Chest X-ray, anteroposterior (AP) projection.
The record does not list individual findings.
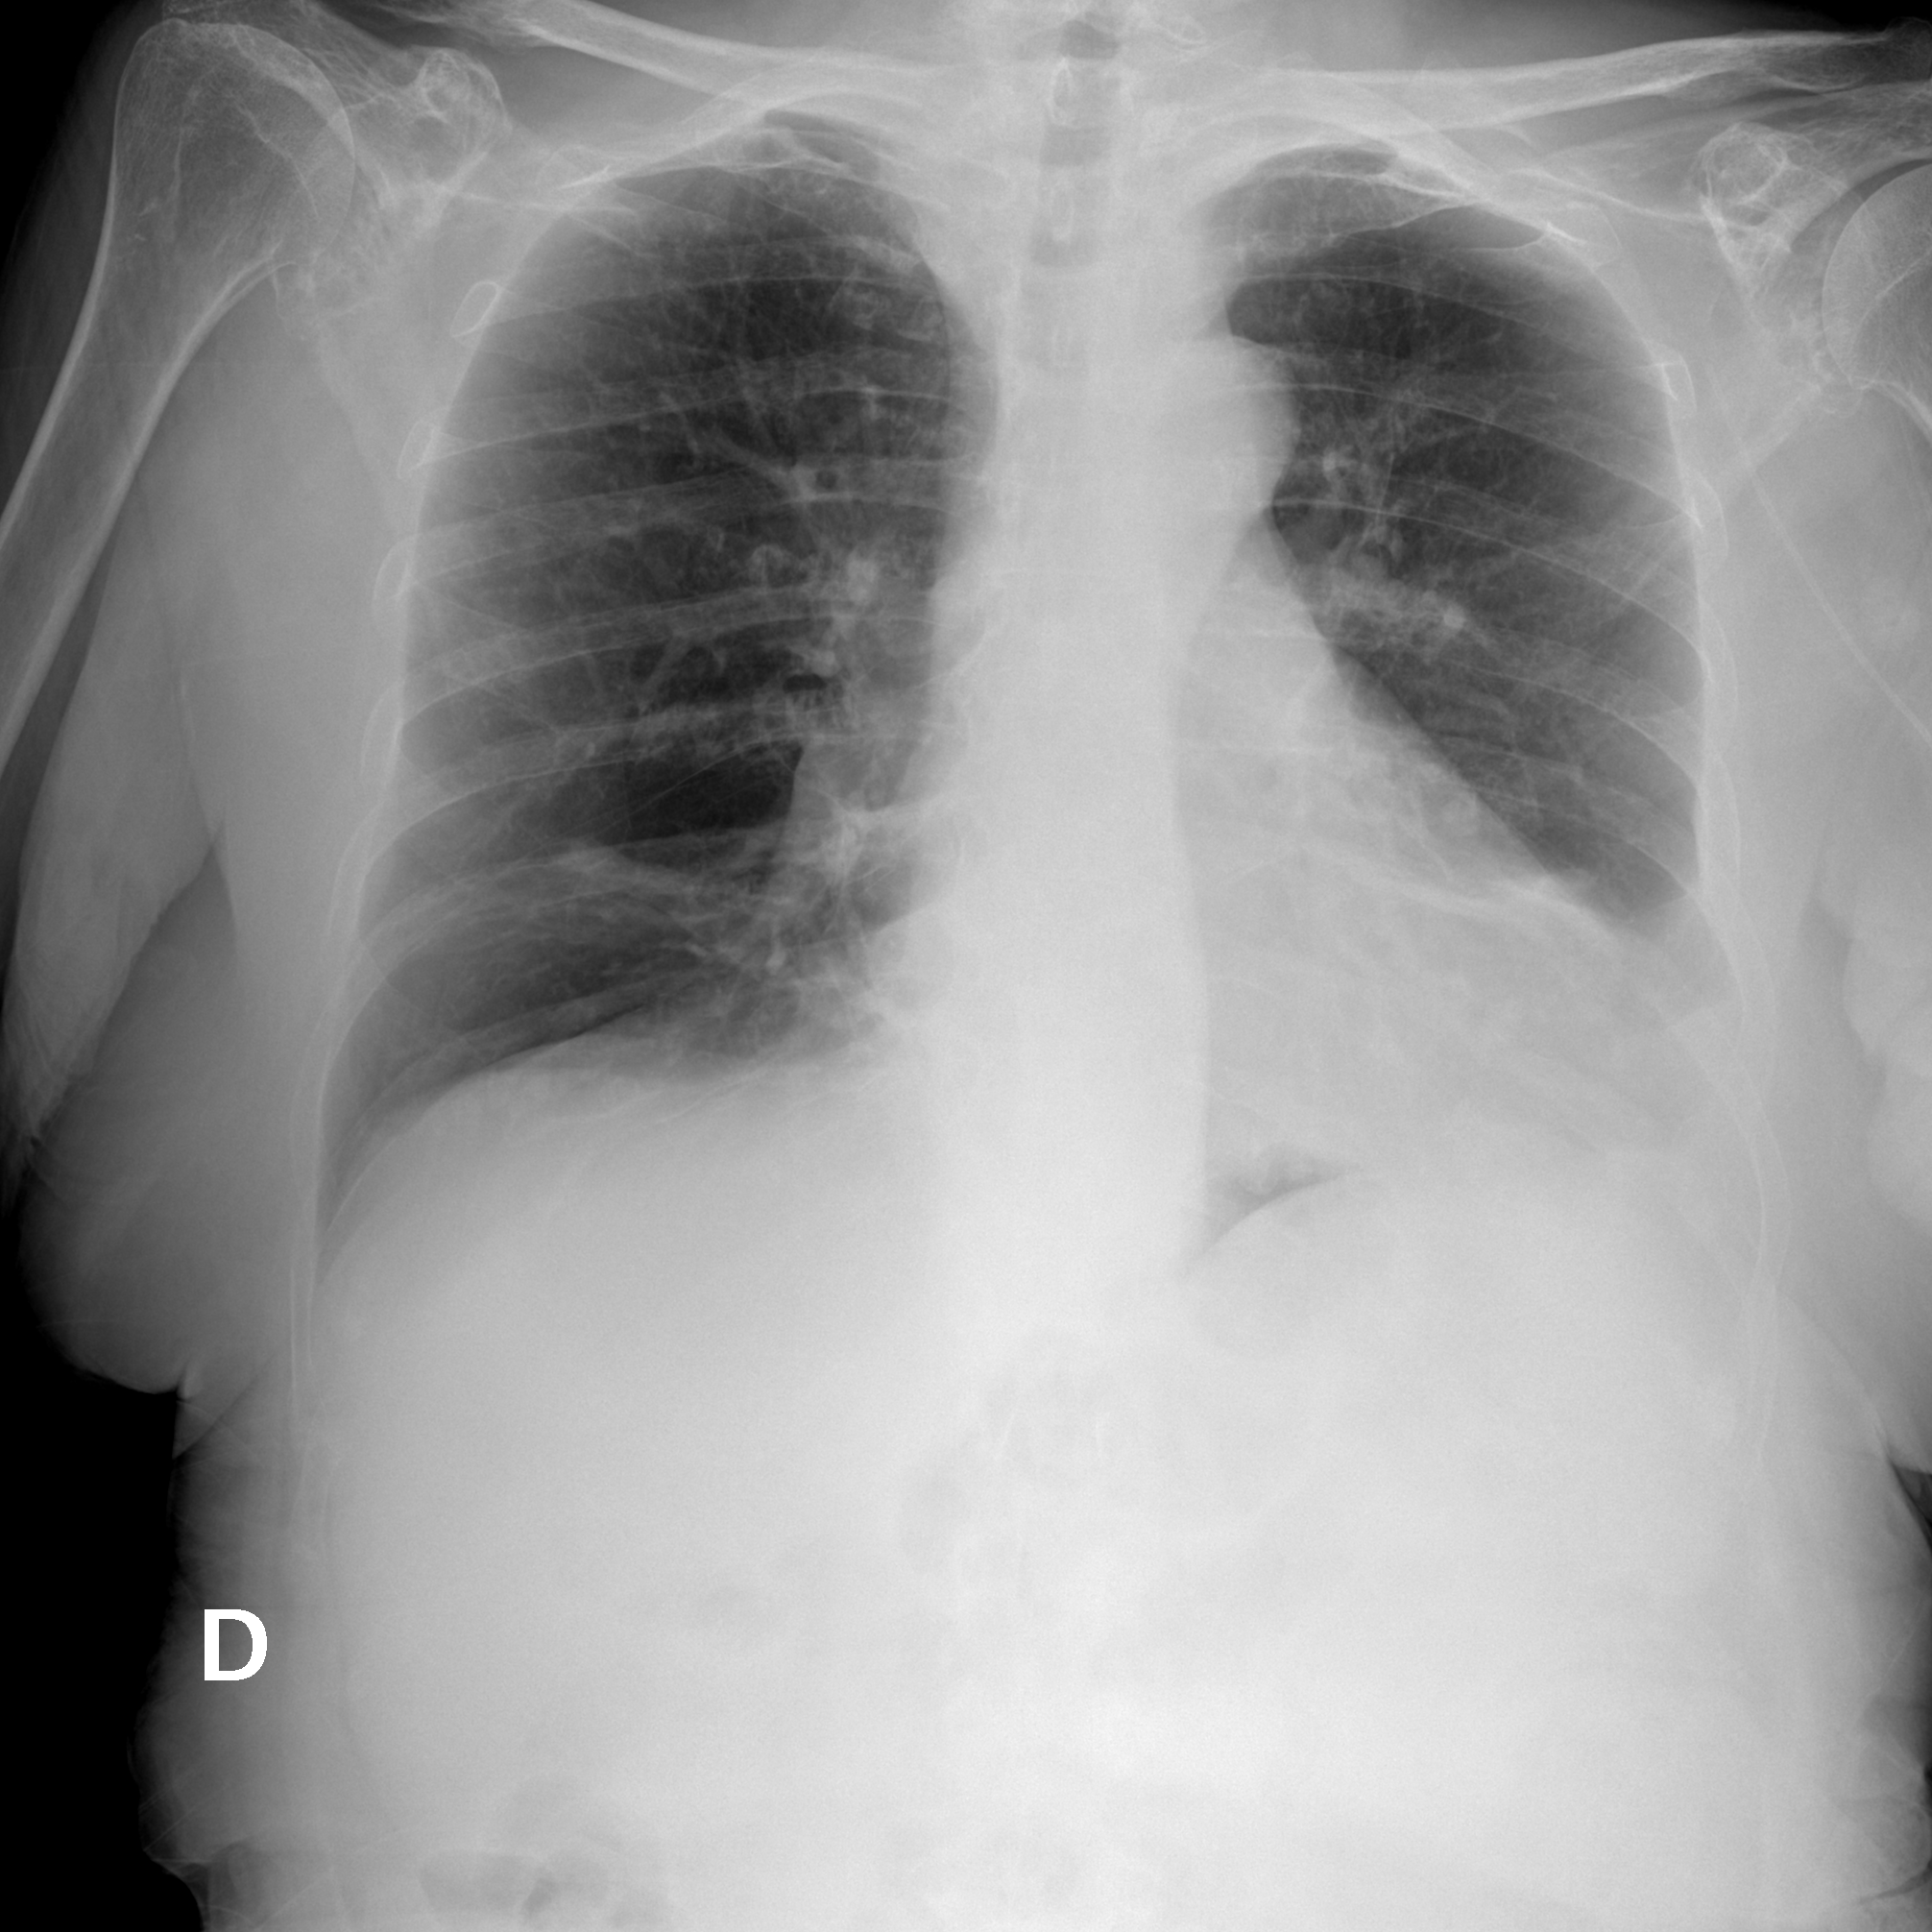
LABORATORY (SARS-CoV-2, nasopharyngeal swab):
Positive.